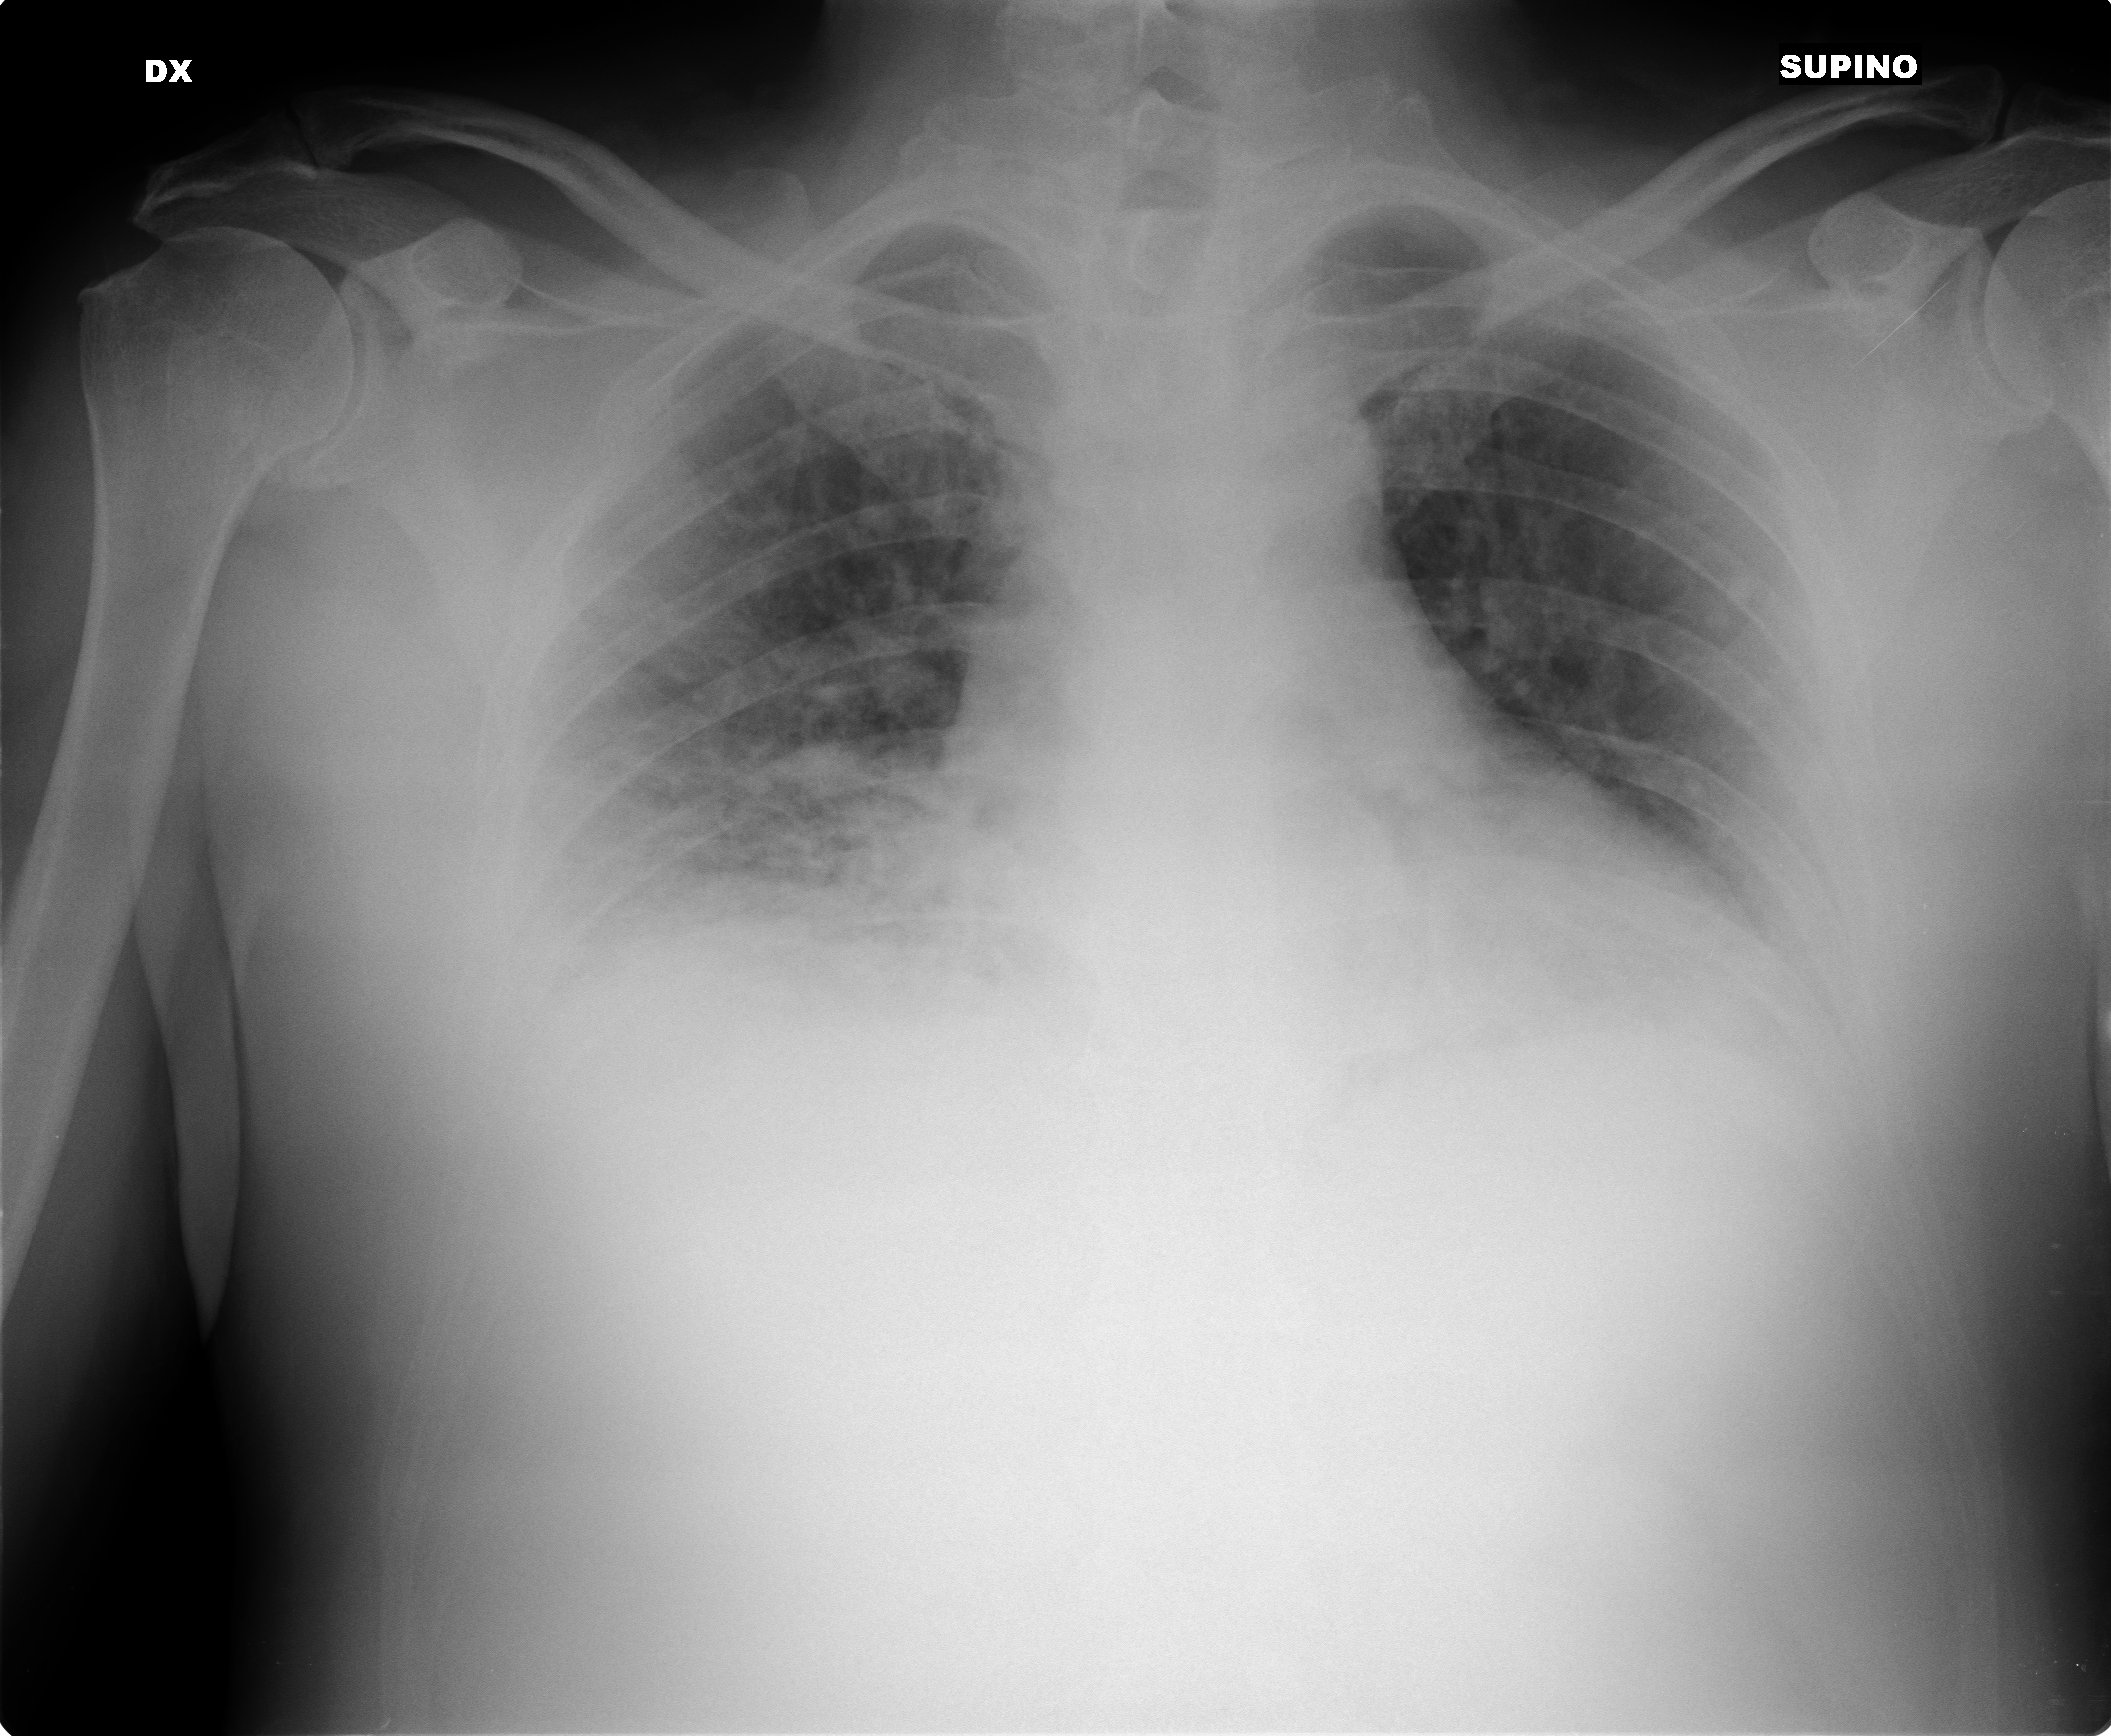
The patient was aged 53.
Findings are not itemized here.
Examination: chest radiograph
Sex: male
Radiologist review: abnormal finding present
COVID-19 swab: positive (virus detected)